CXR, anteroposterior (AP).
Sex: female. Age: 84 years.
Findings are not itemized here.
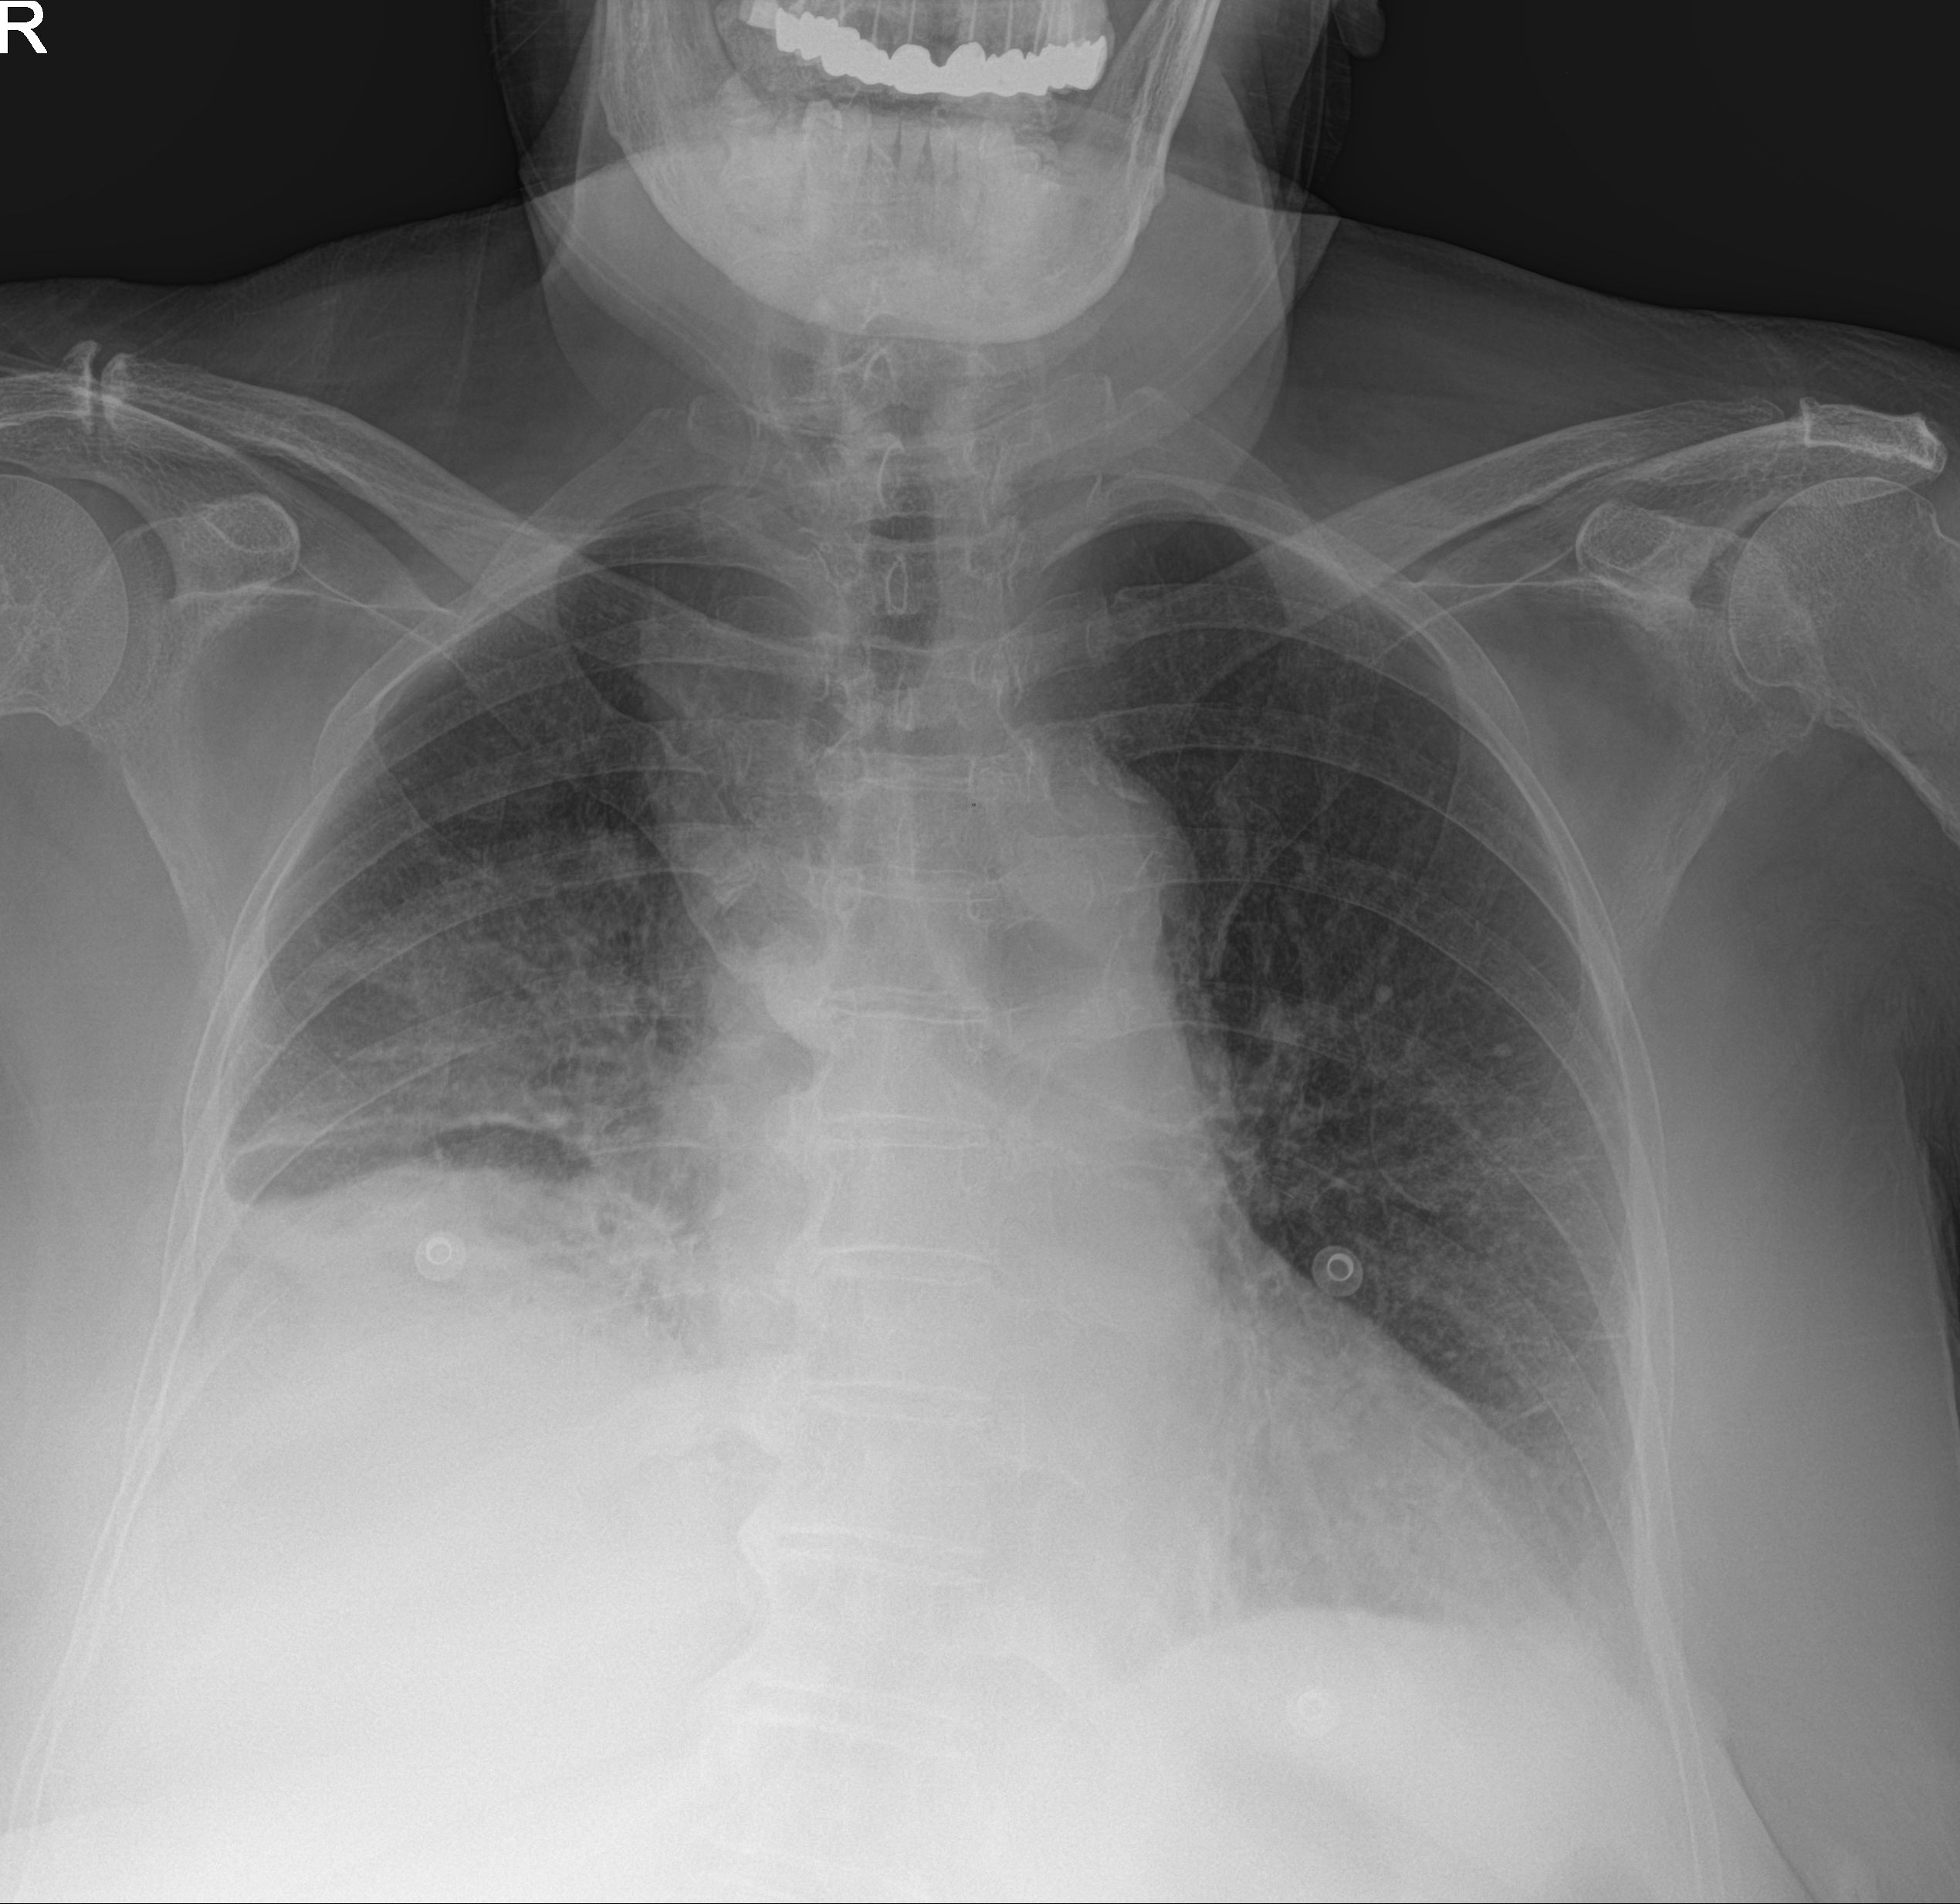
The patient's COVID-19 swab test came back positive.